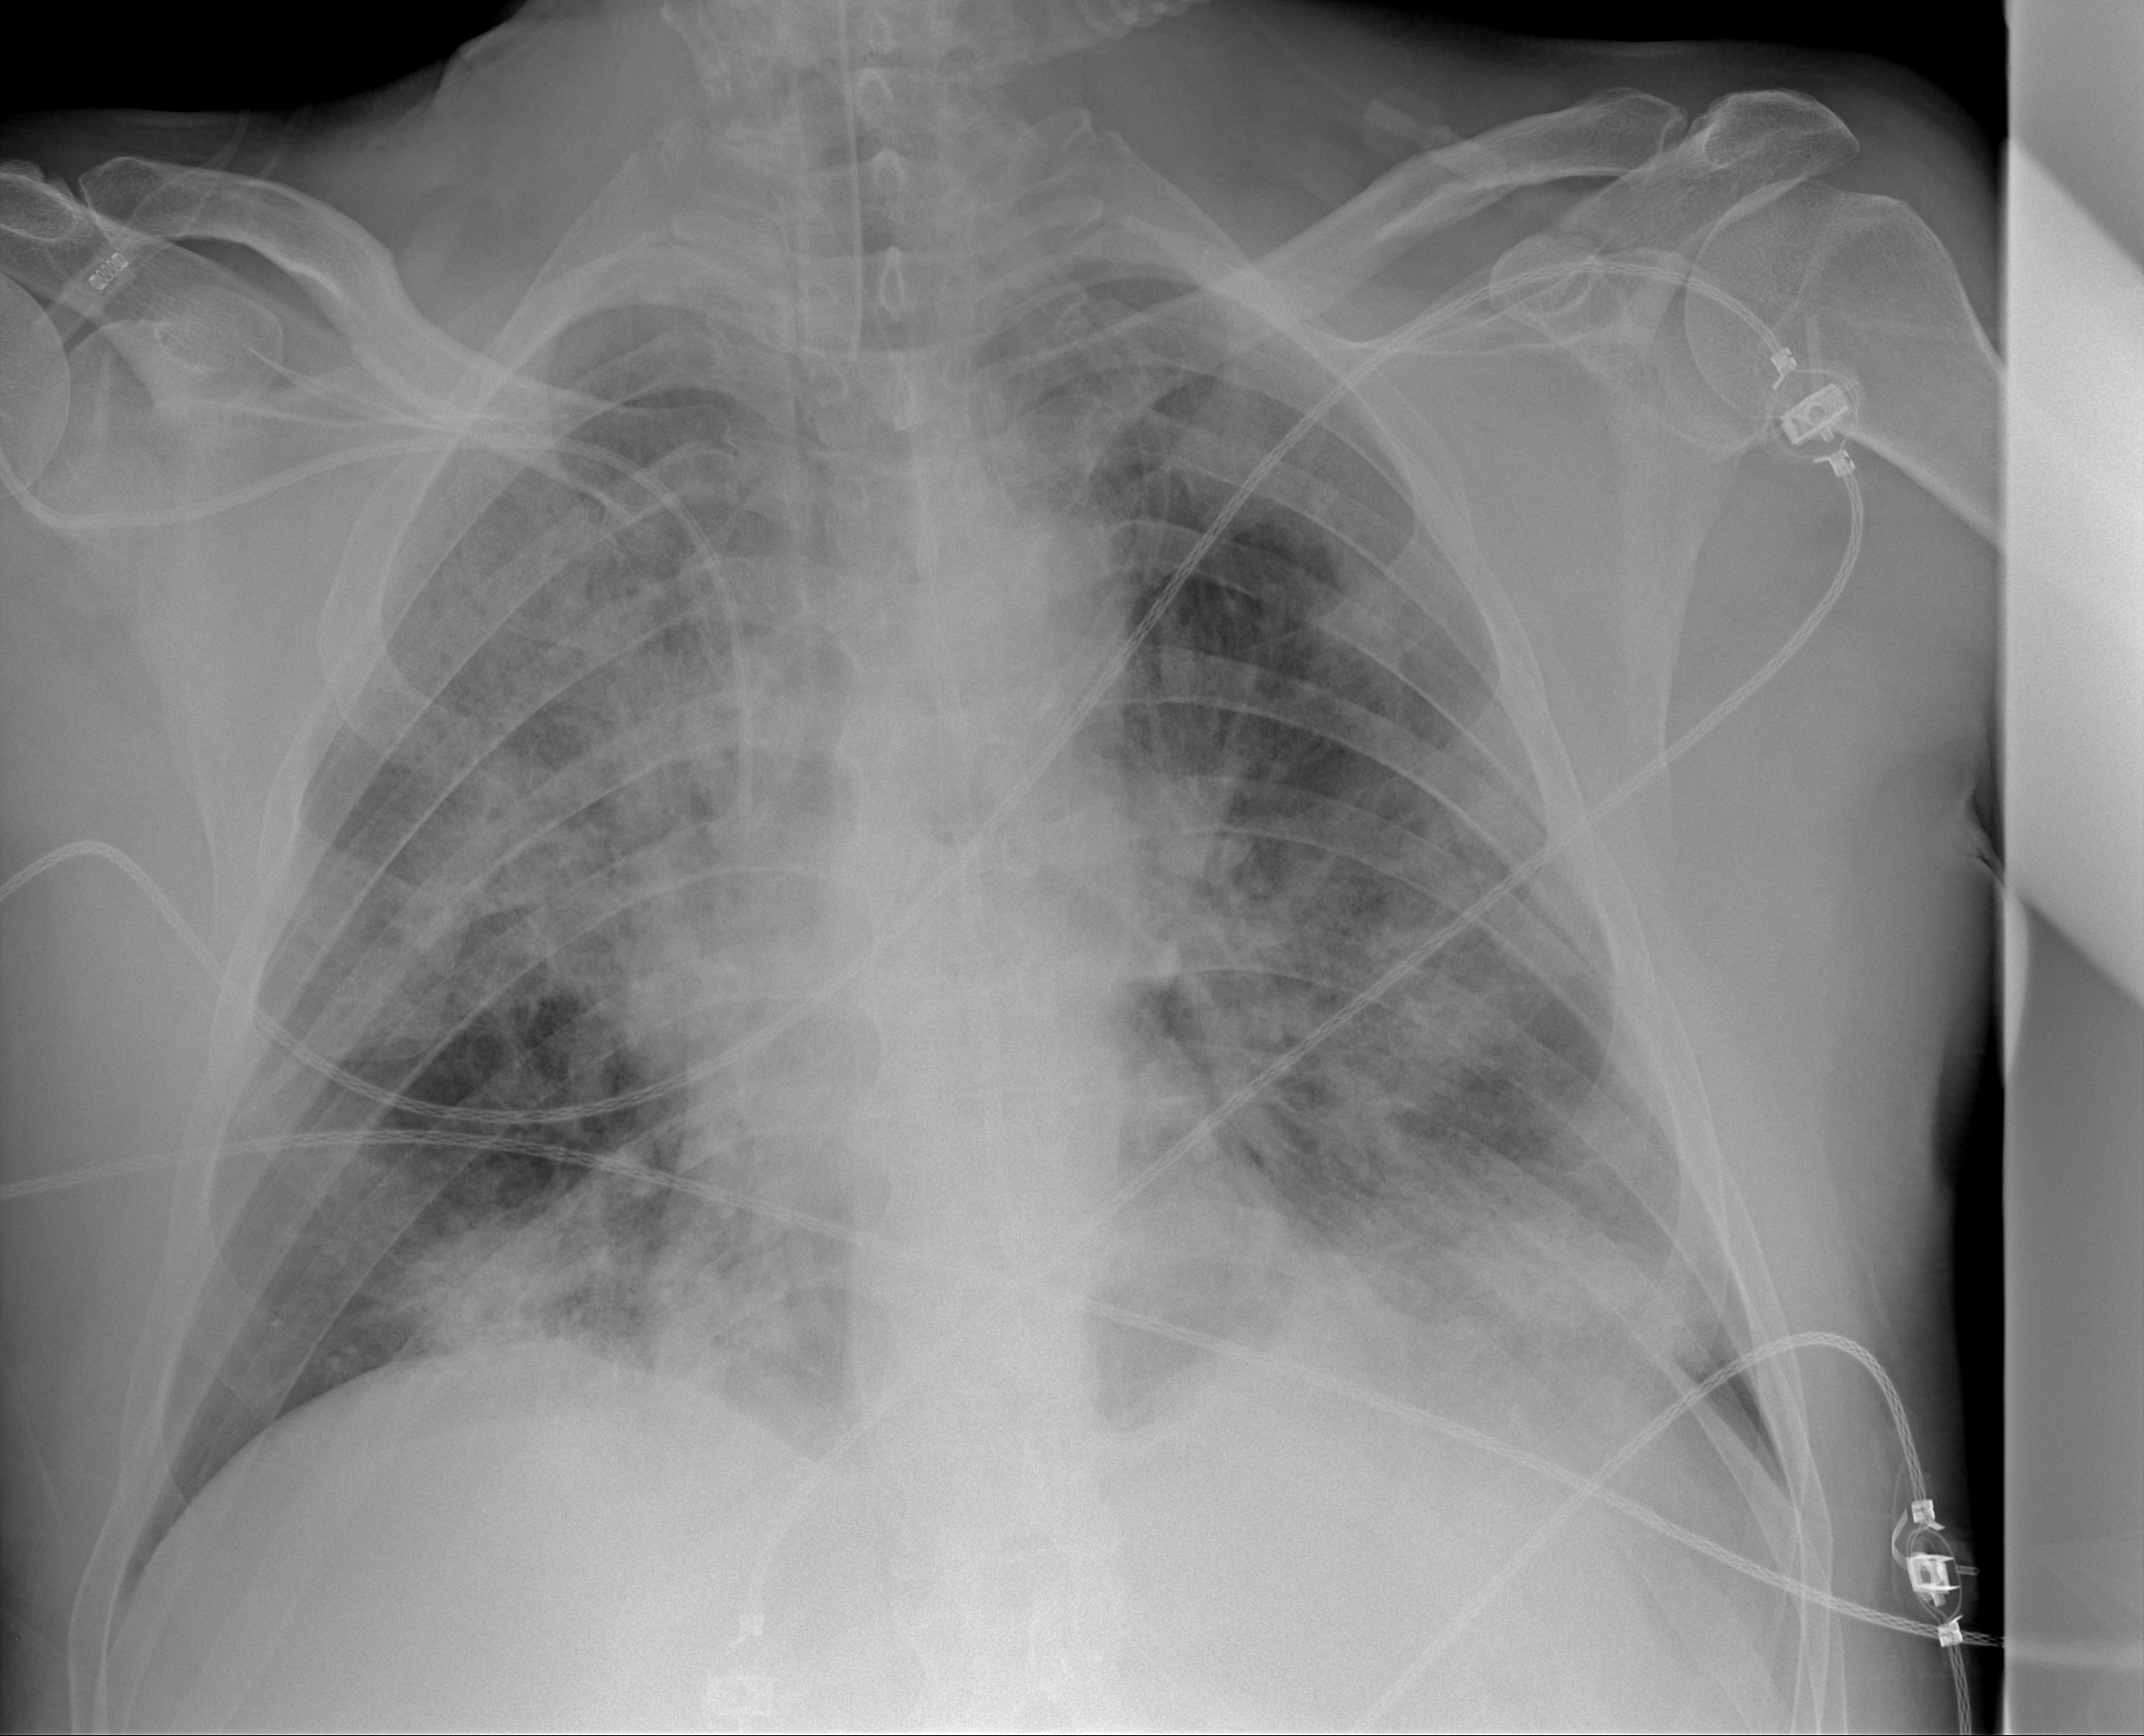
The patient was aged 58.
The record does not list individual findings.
Examination: chest radiograph
Projection: AP
Sex: male
COVID-19 swab: positive (virus detected)
Radiologist review: abnormal (finding recorded)